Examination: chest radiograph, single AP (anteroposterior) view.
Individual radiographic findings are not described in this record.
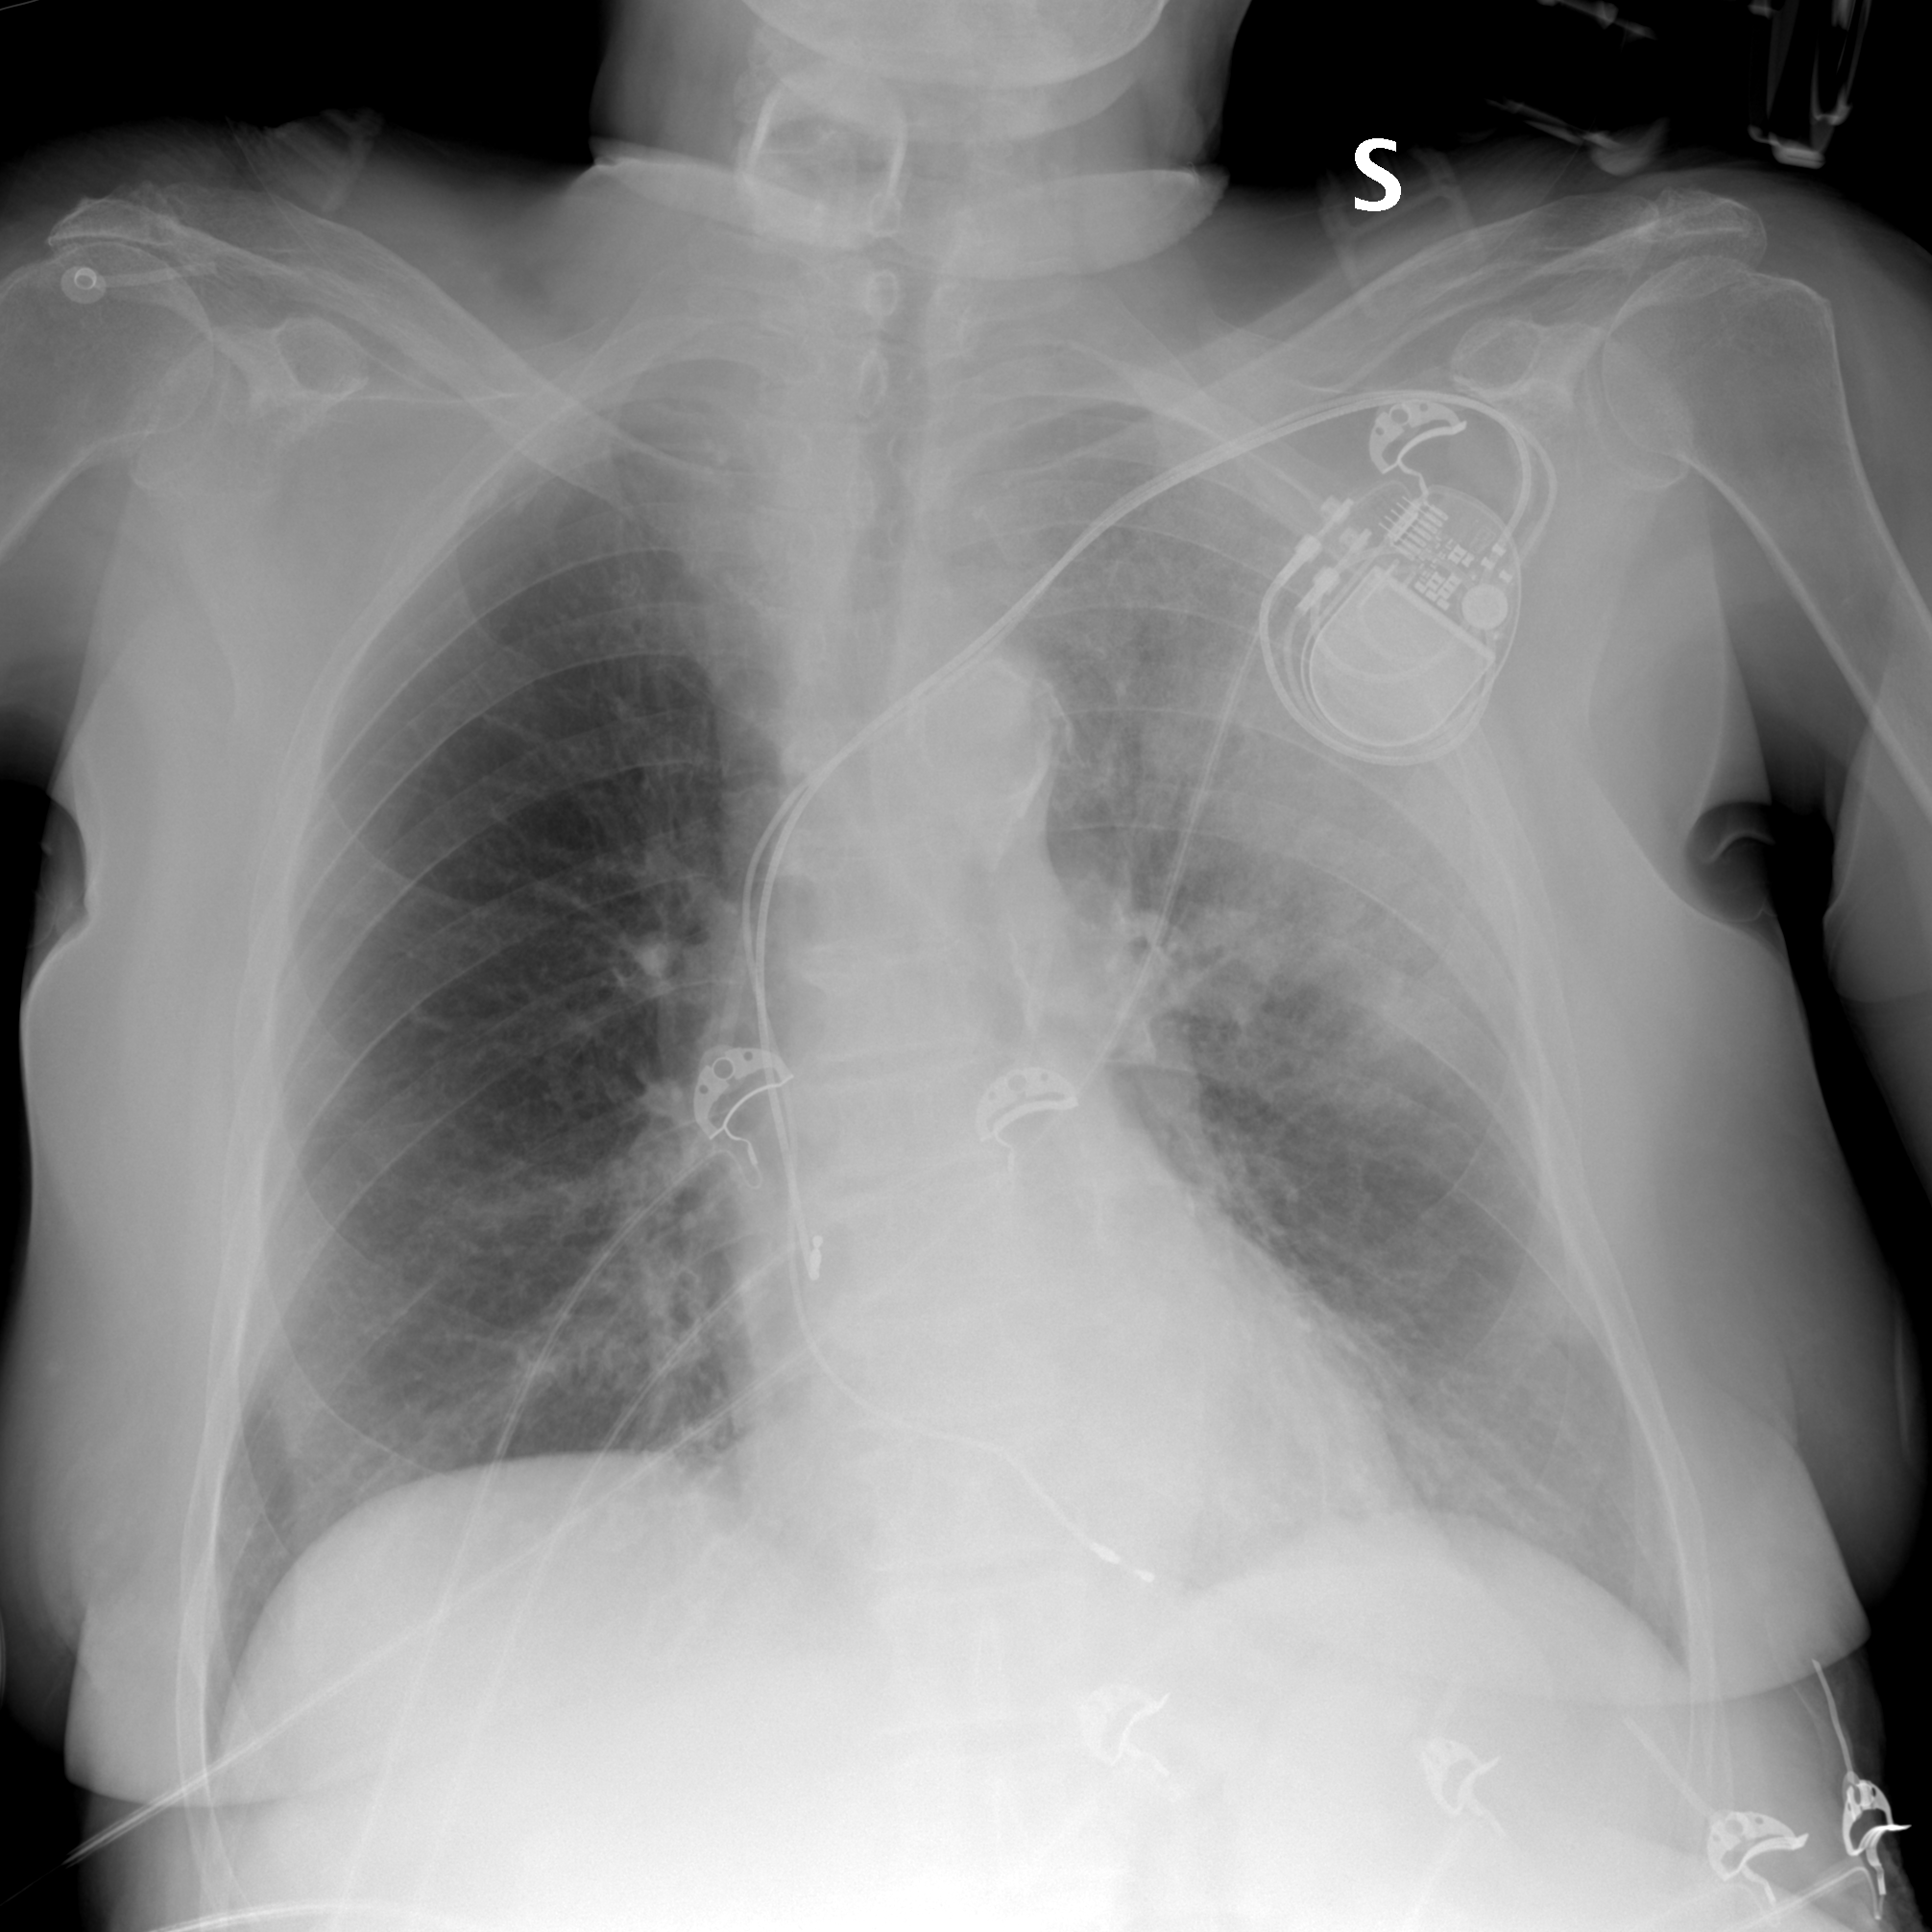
COVID-19 swab: positive (virus detected)